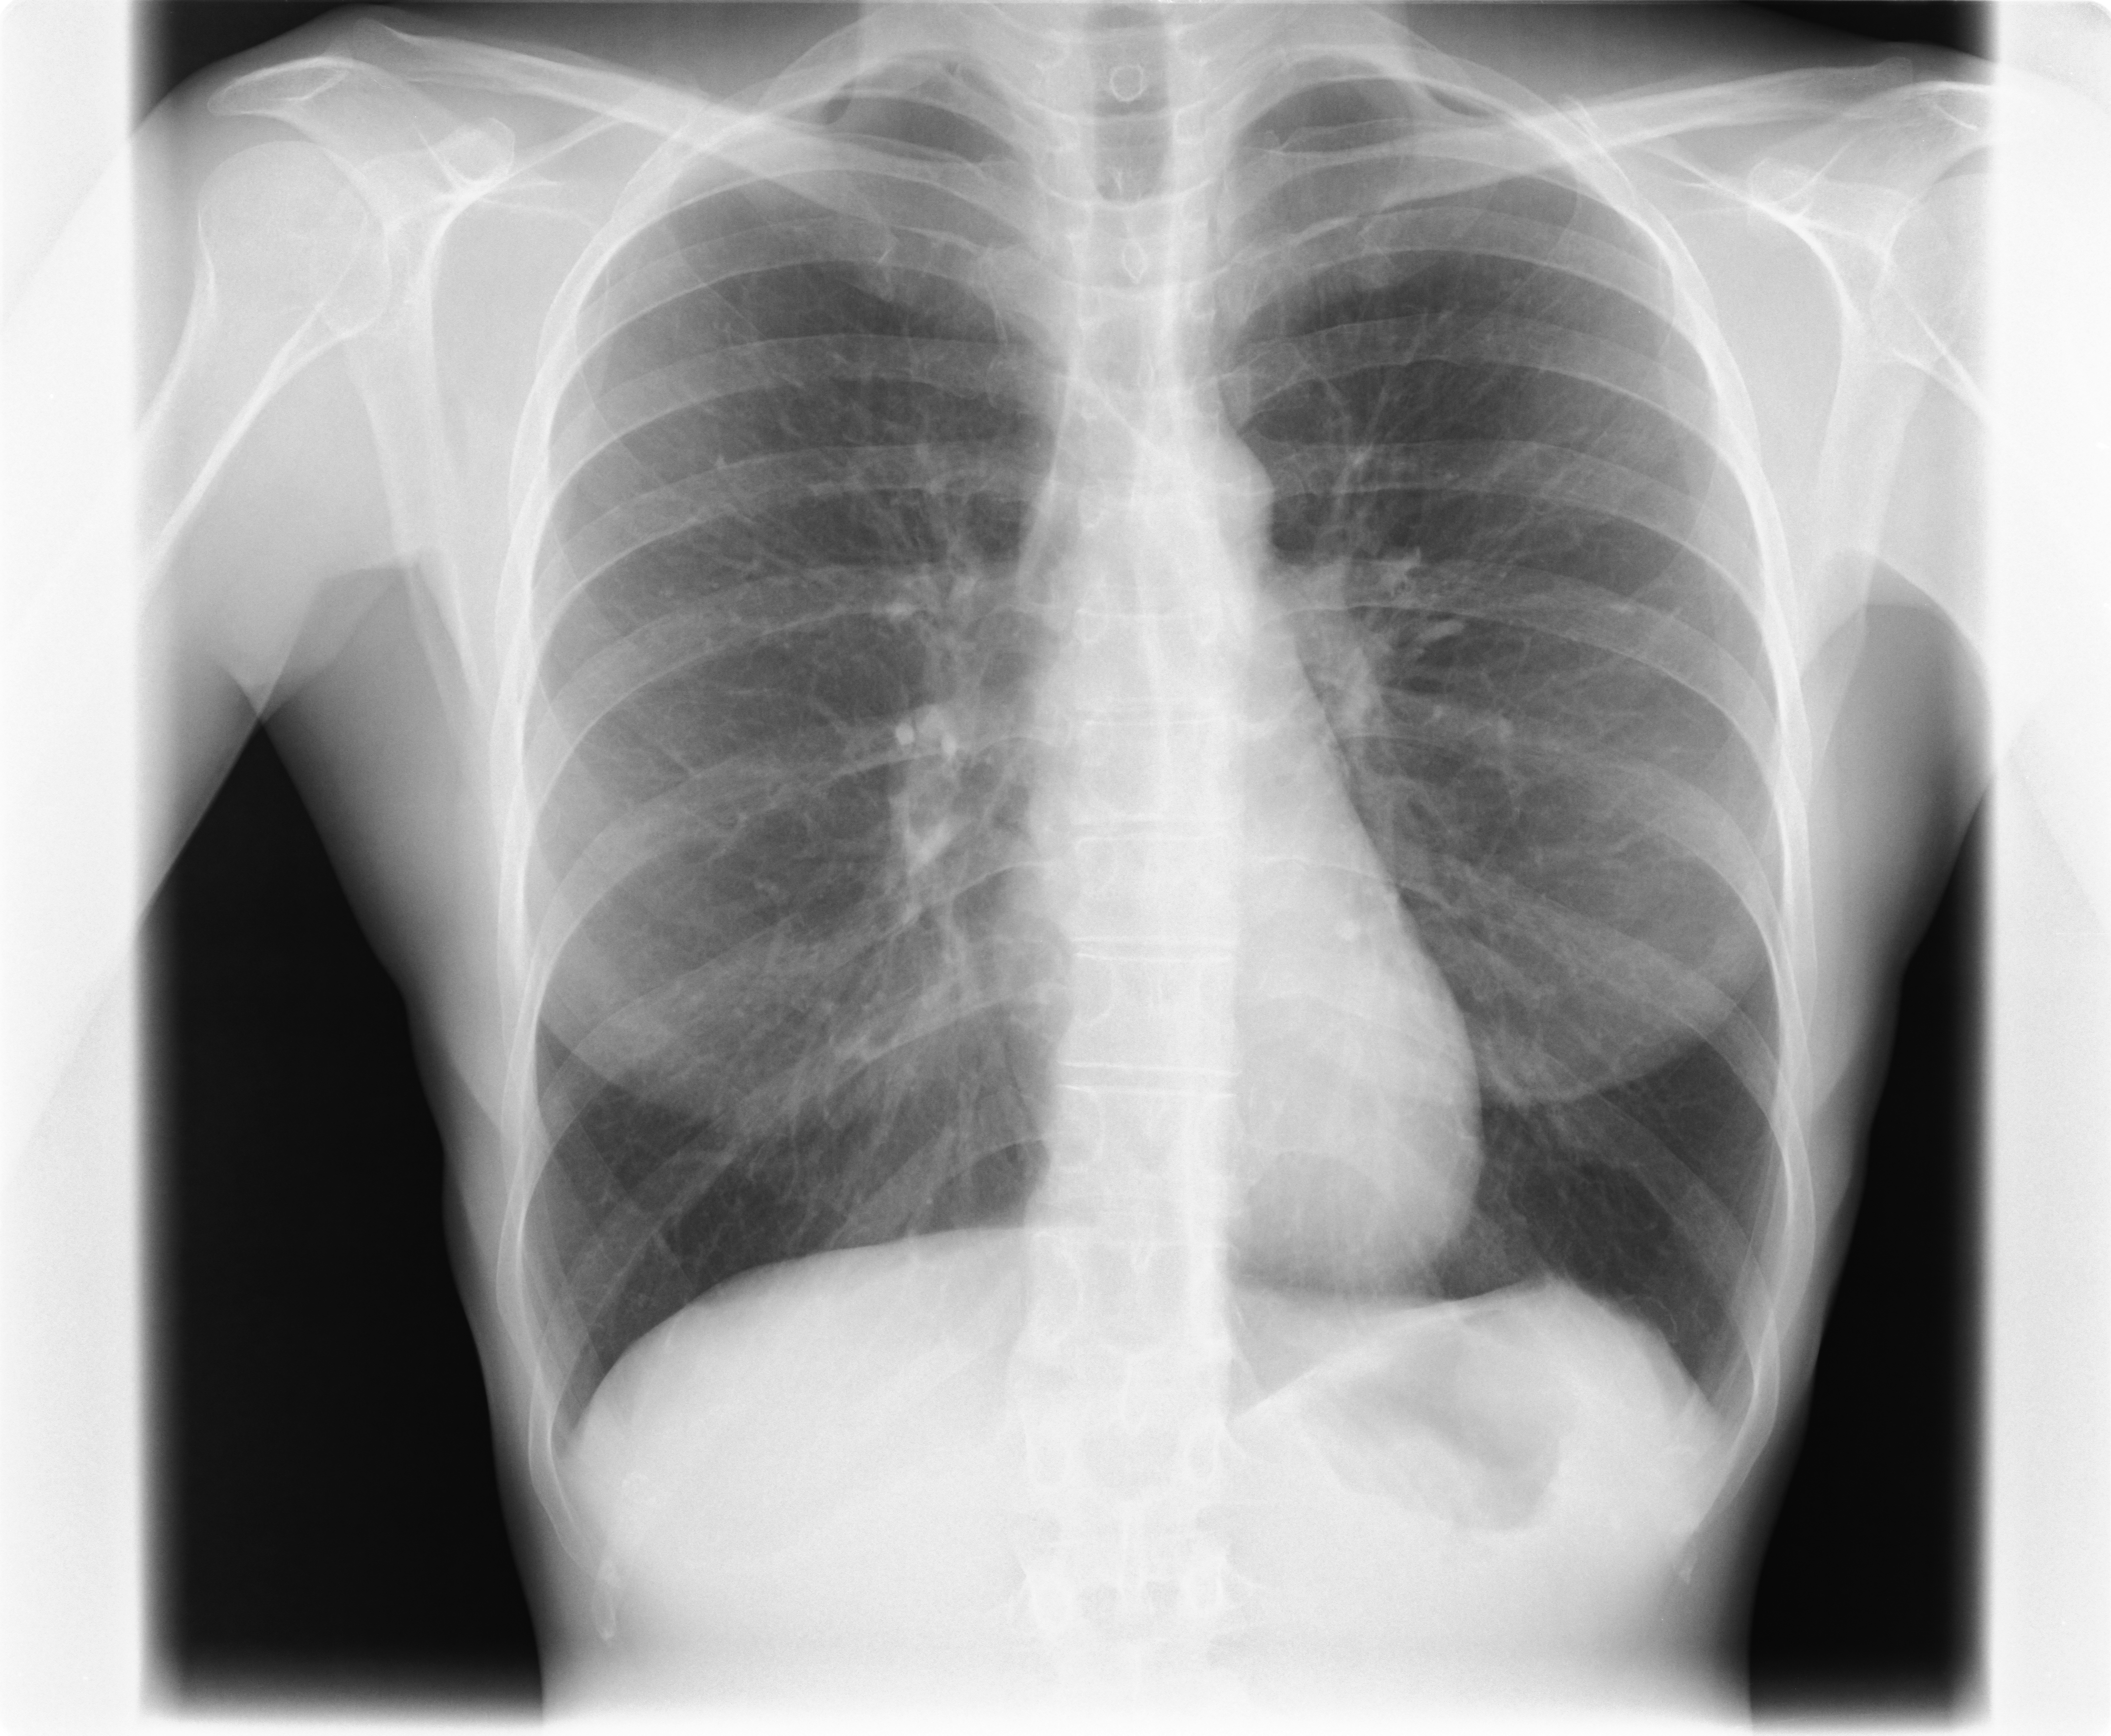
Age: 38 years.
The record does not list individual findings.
Examination: chest radiograph.
Review by radiologists found no apparent lung pathology.
The patient tested negative for COVID-19 on a nasopharyngeal swab.